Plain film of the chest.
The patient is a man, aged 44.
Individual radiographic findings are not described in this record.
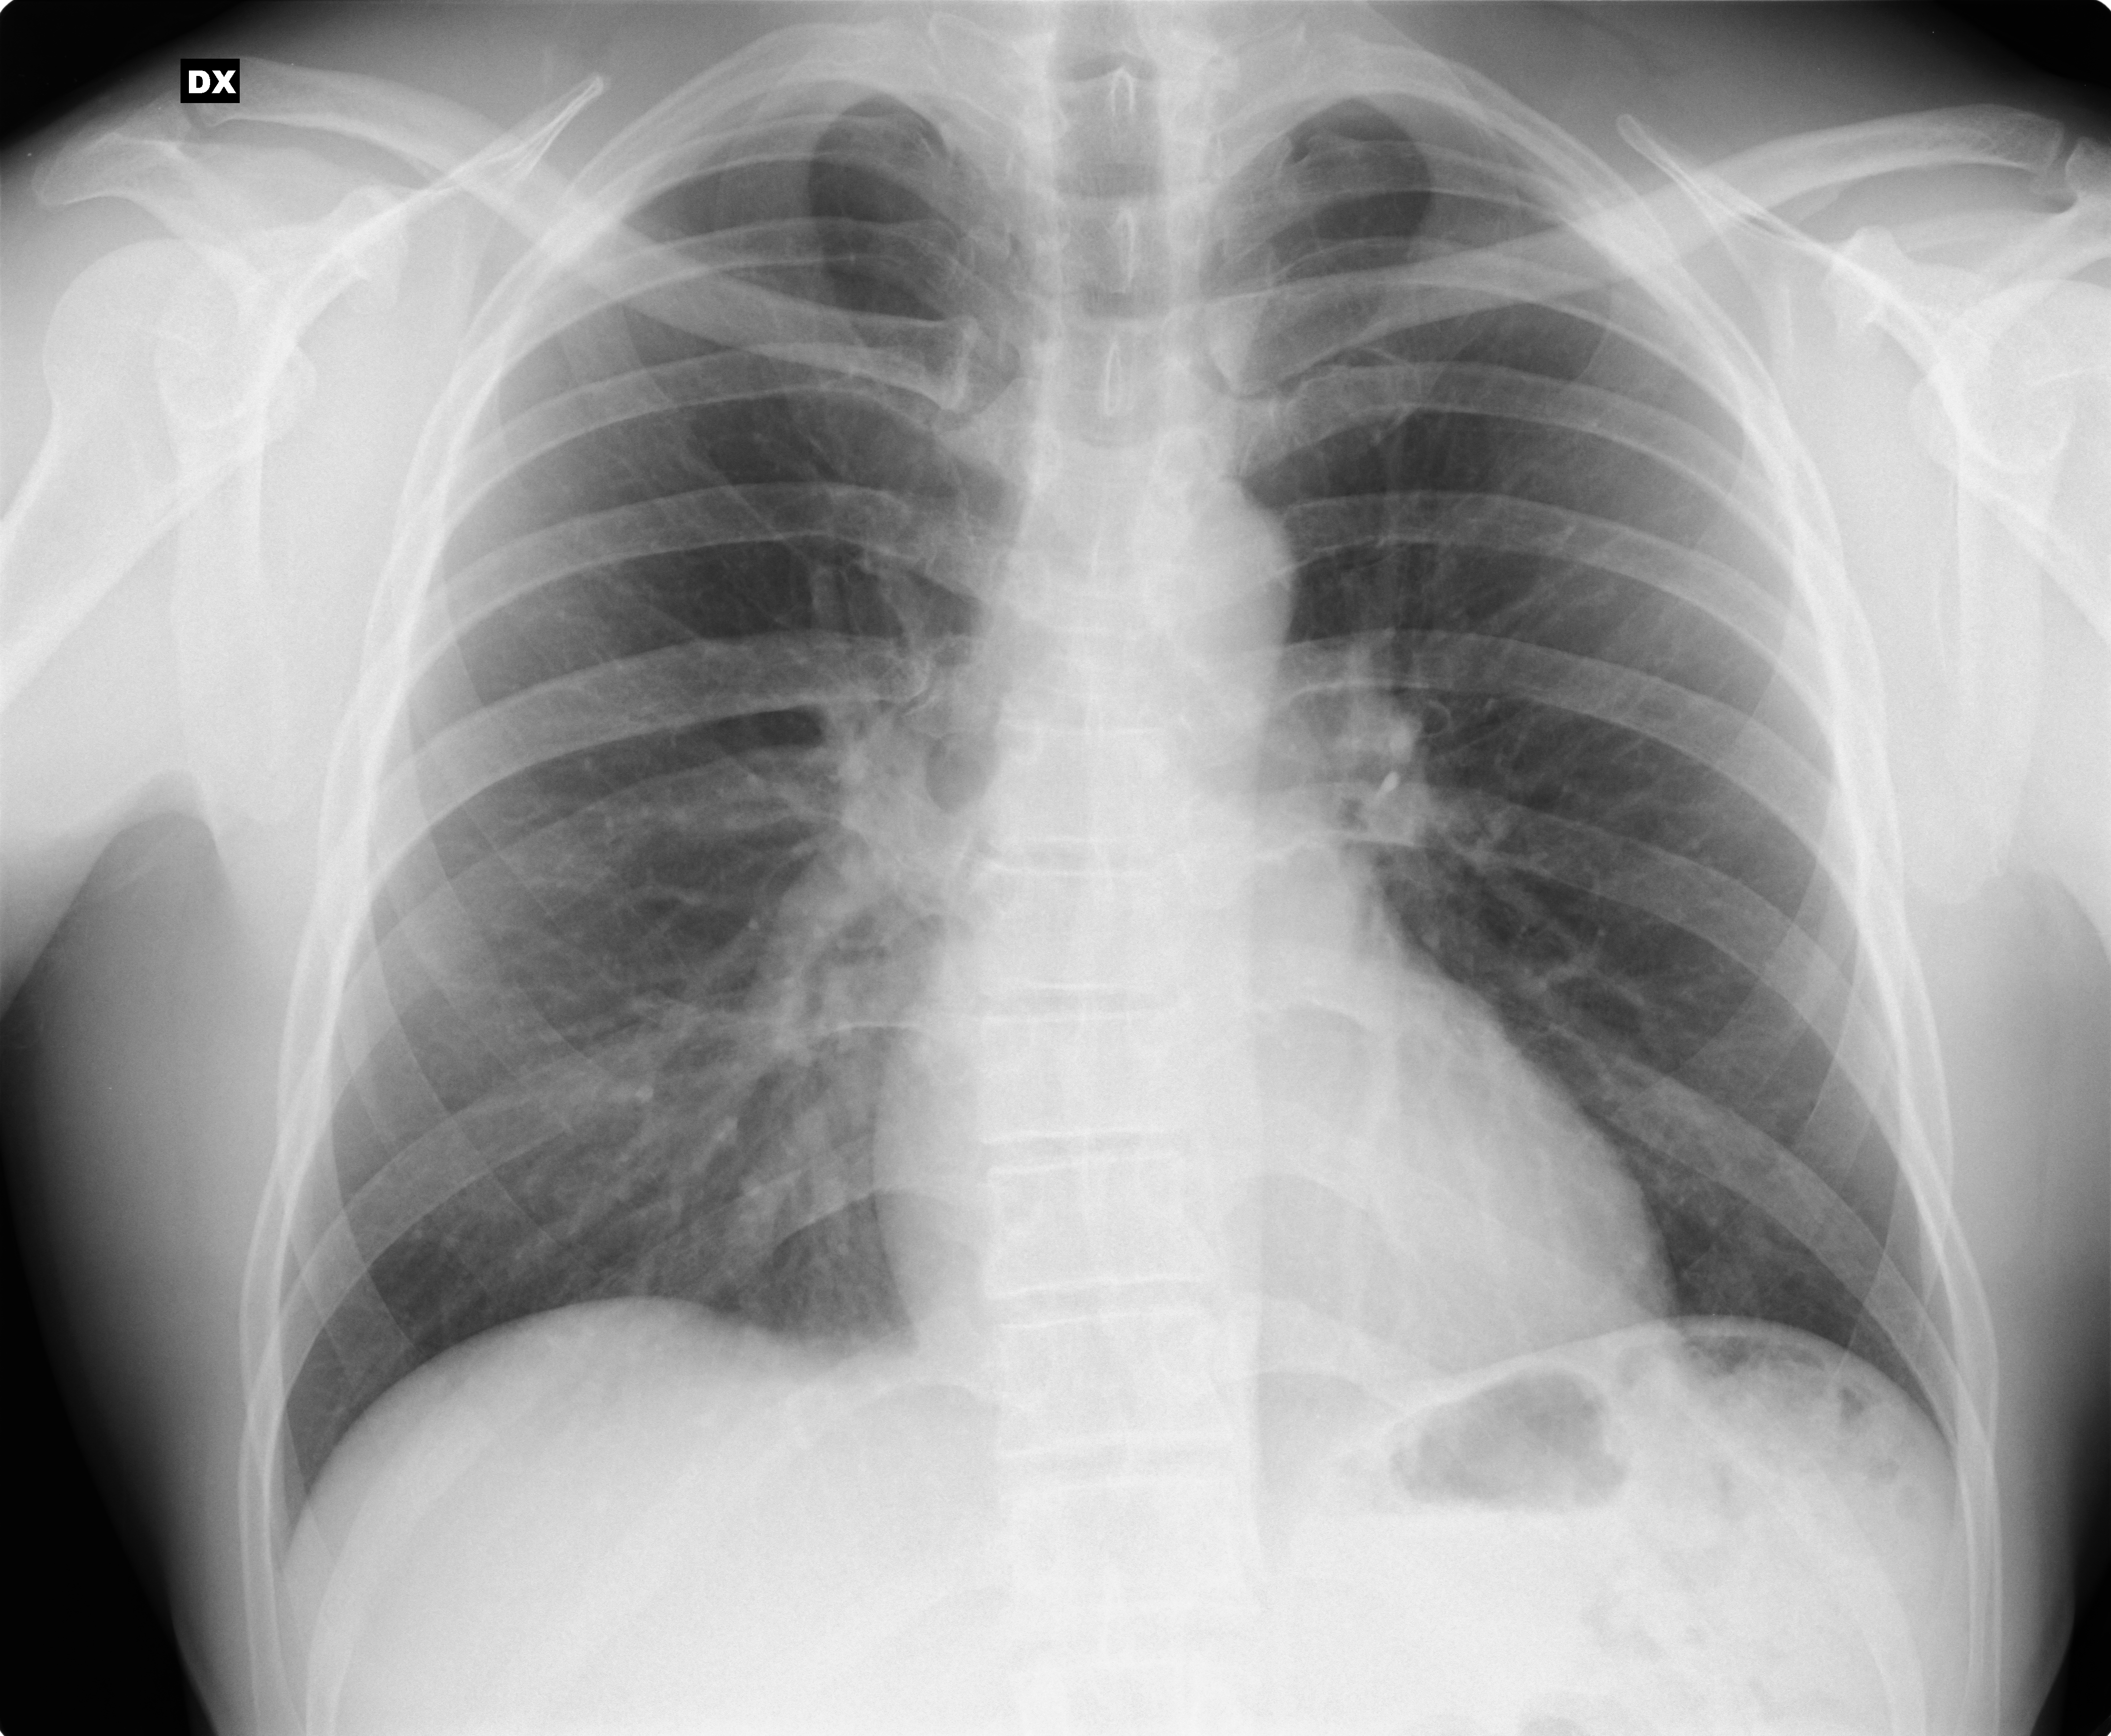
The patient's COVID-19 swab test came back positive.
On radiologist review, no apparent lung pathology was seen.